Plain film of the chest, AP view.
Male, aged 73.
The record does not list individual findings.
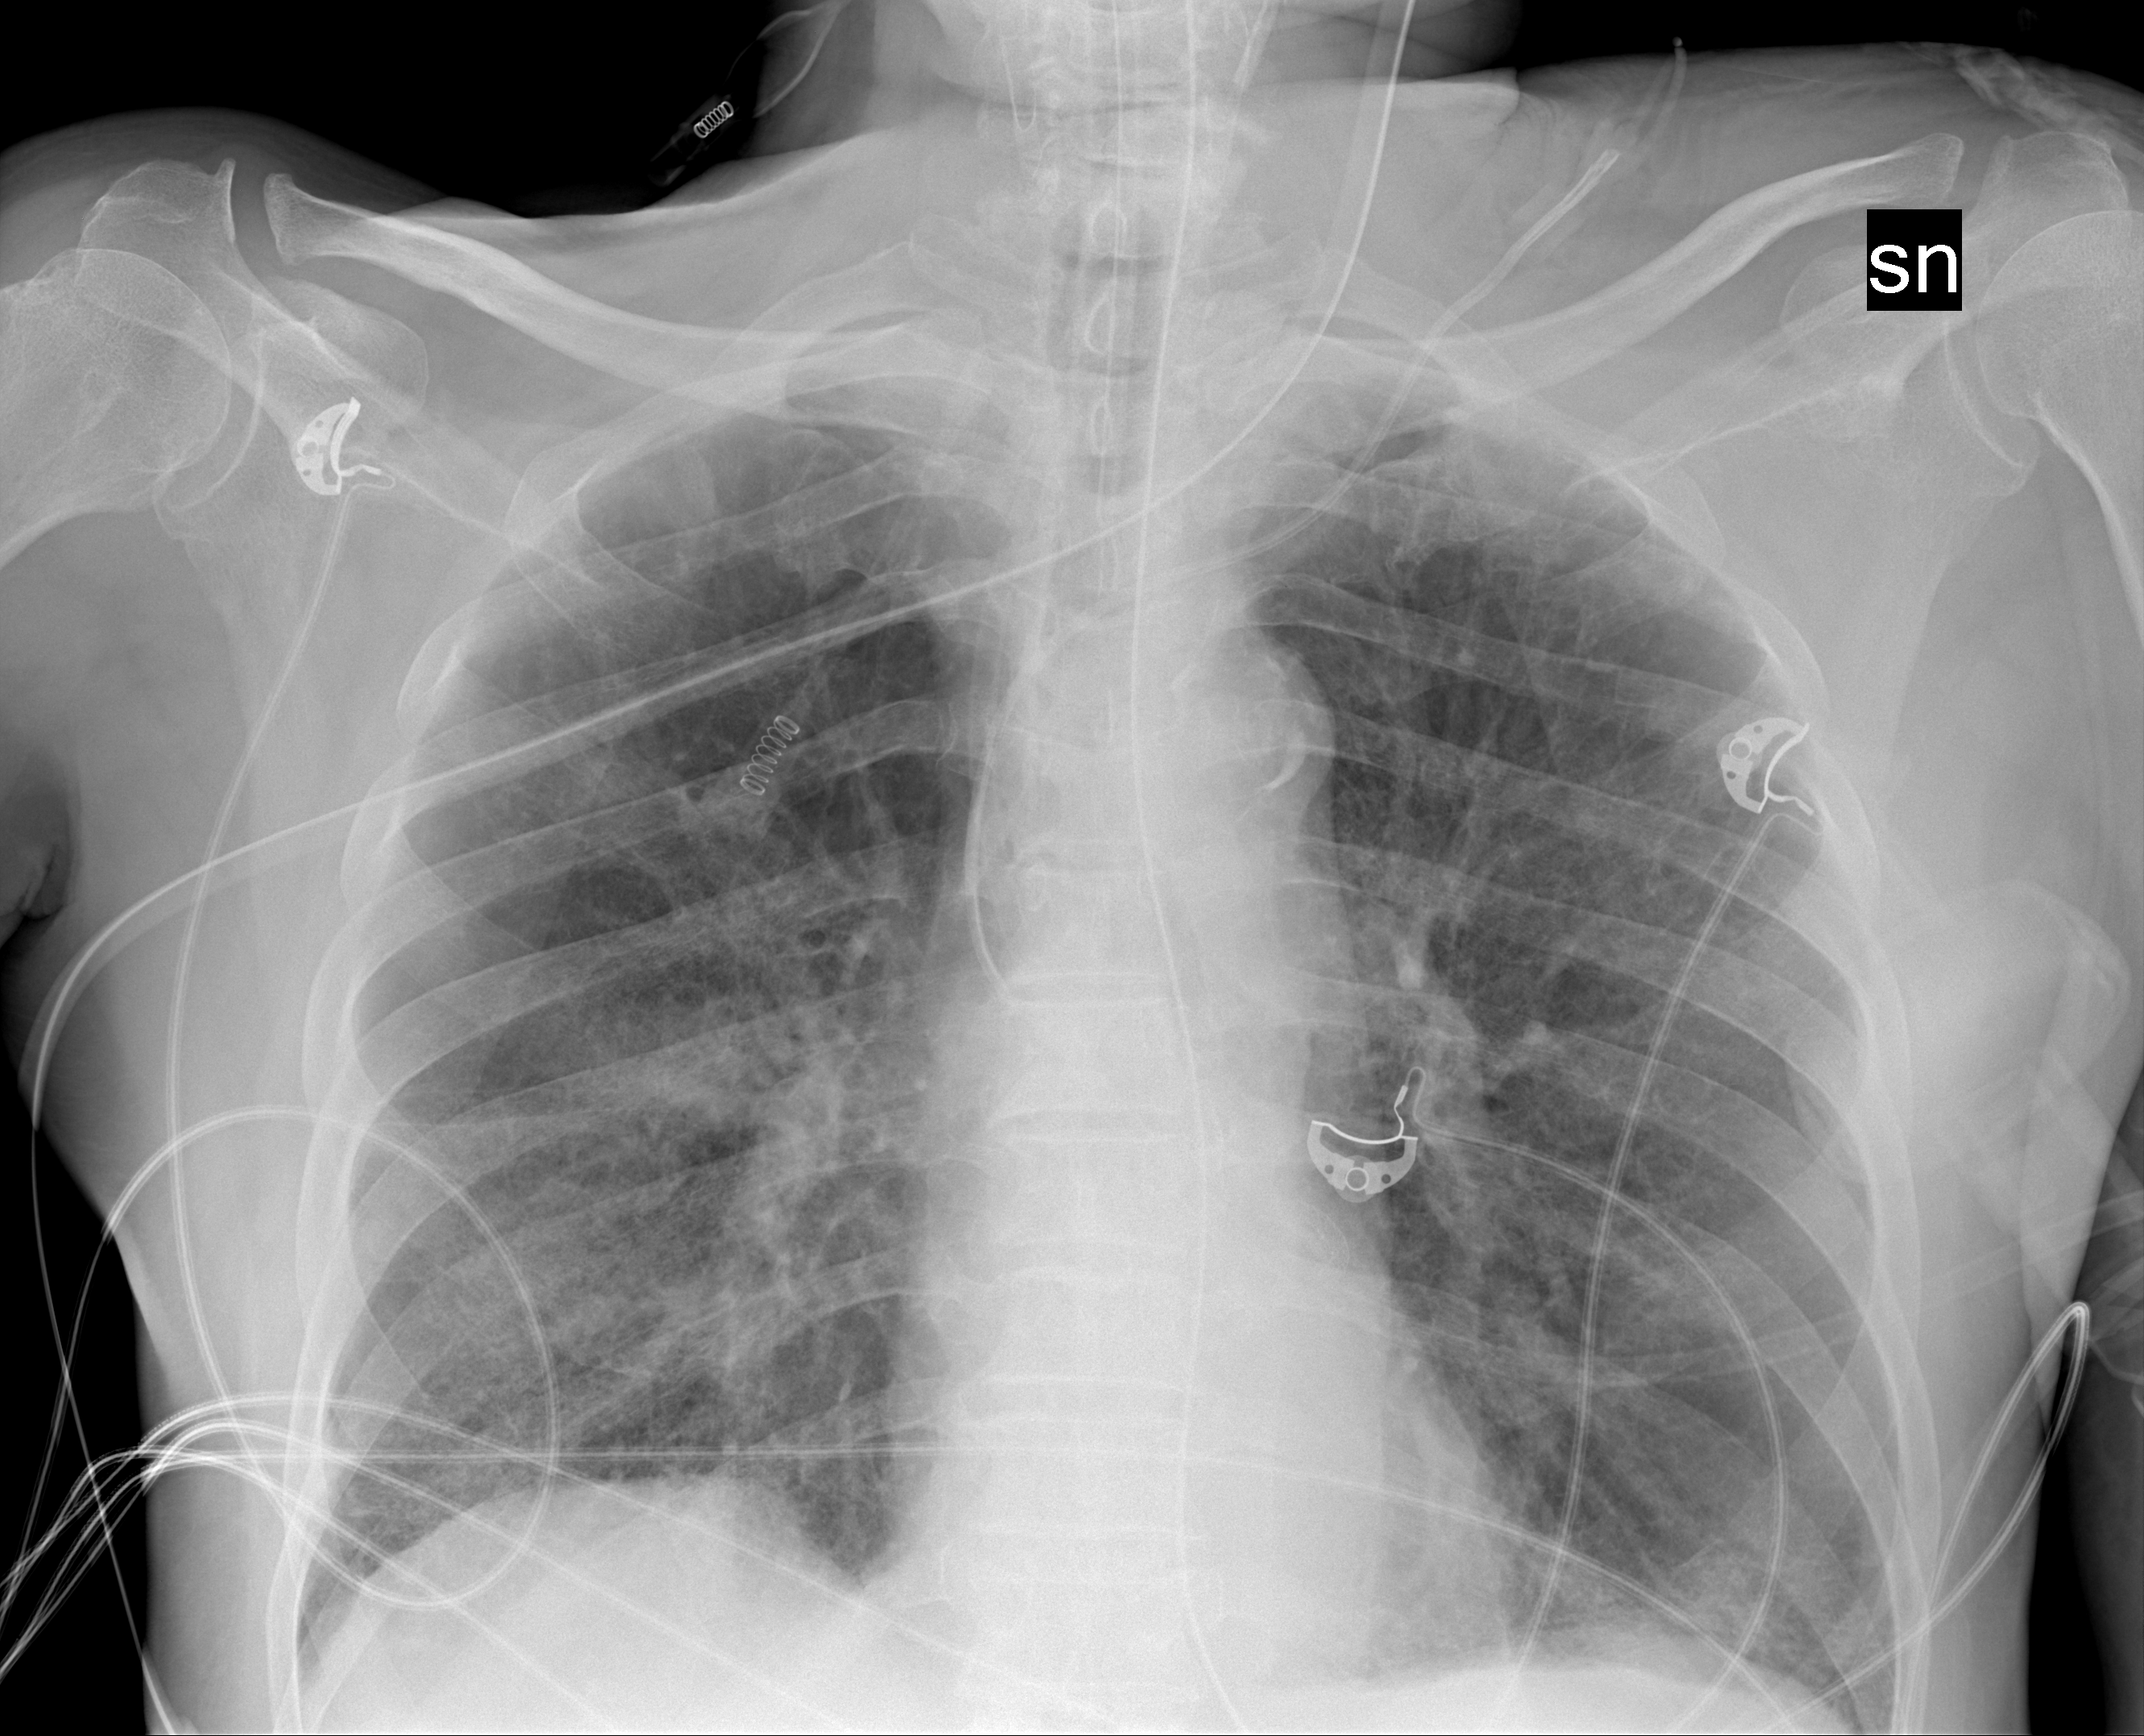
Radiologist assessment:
Abnormal finding present.
SARS-CoV-2 swab:
Positive (virus detected).